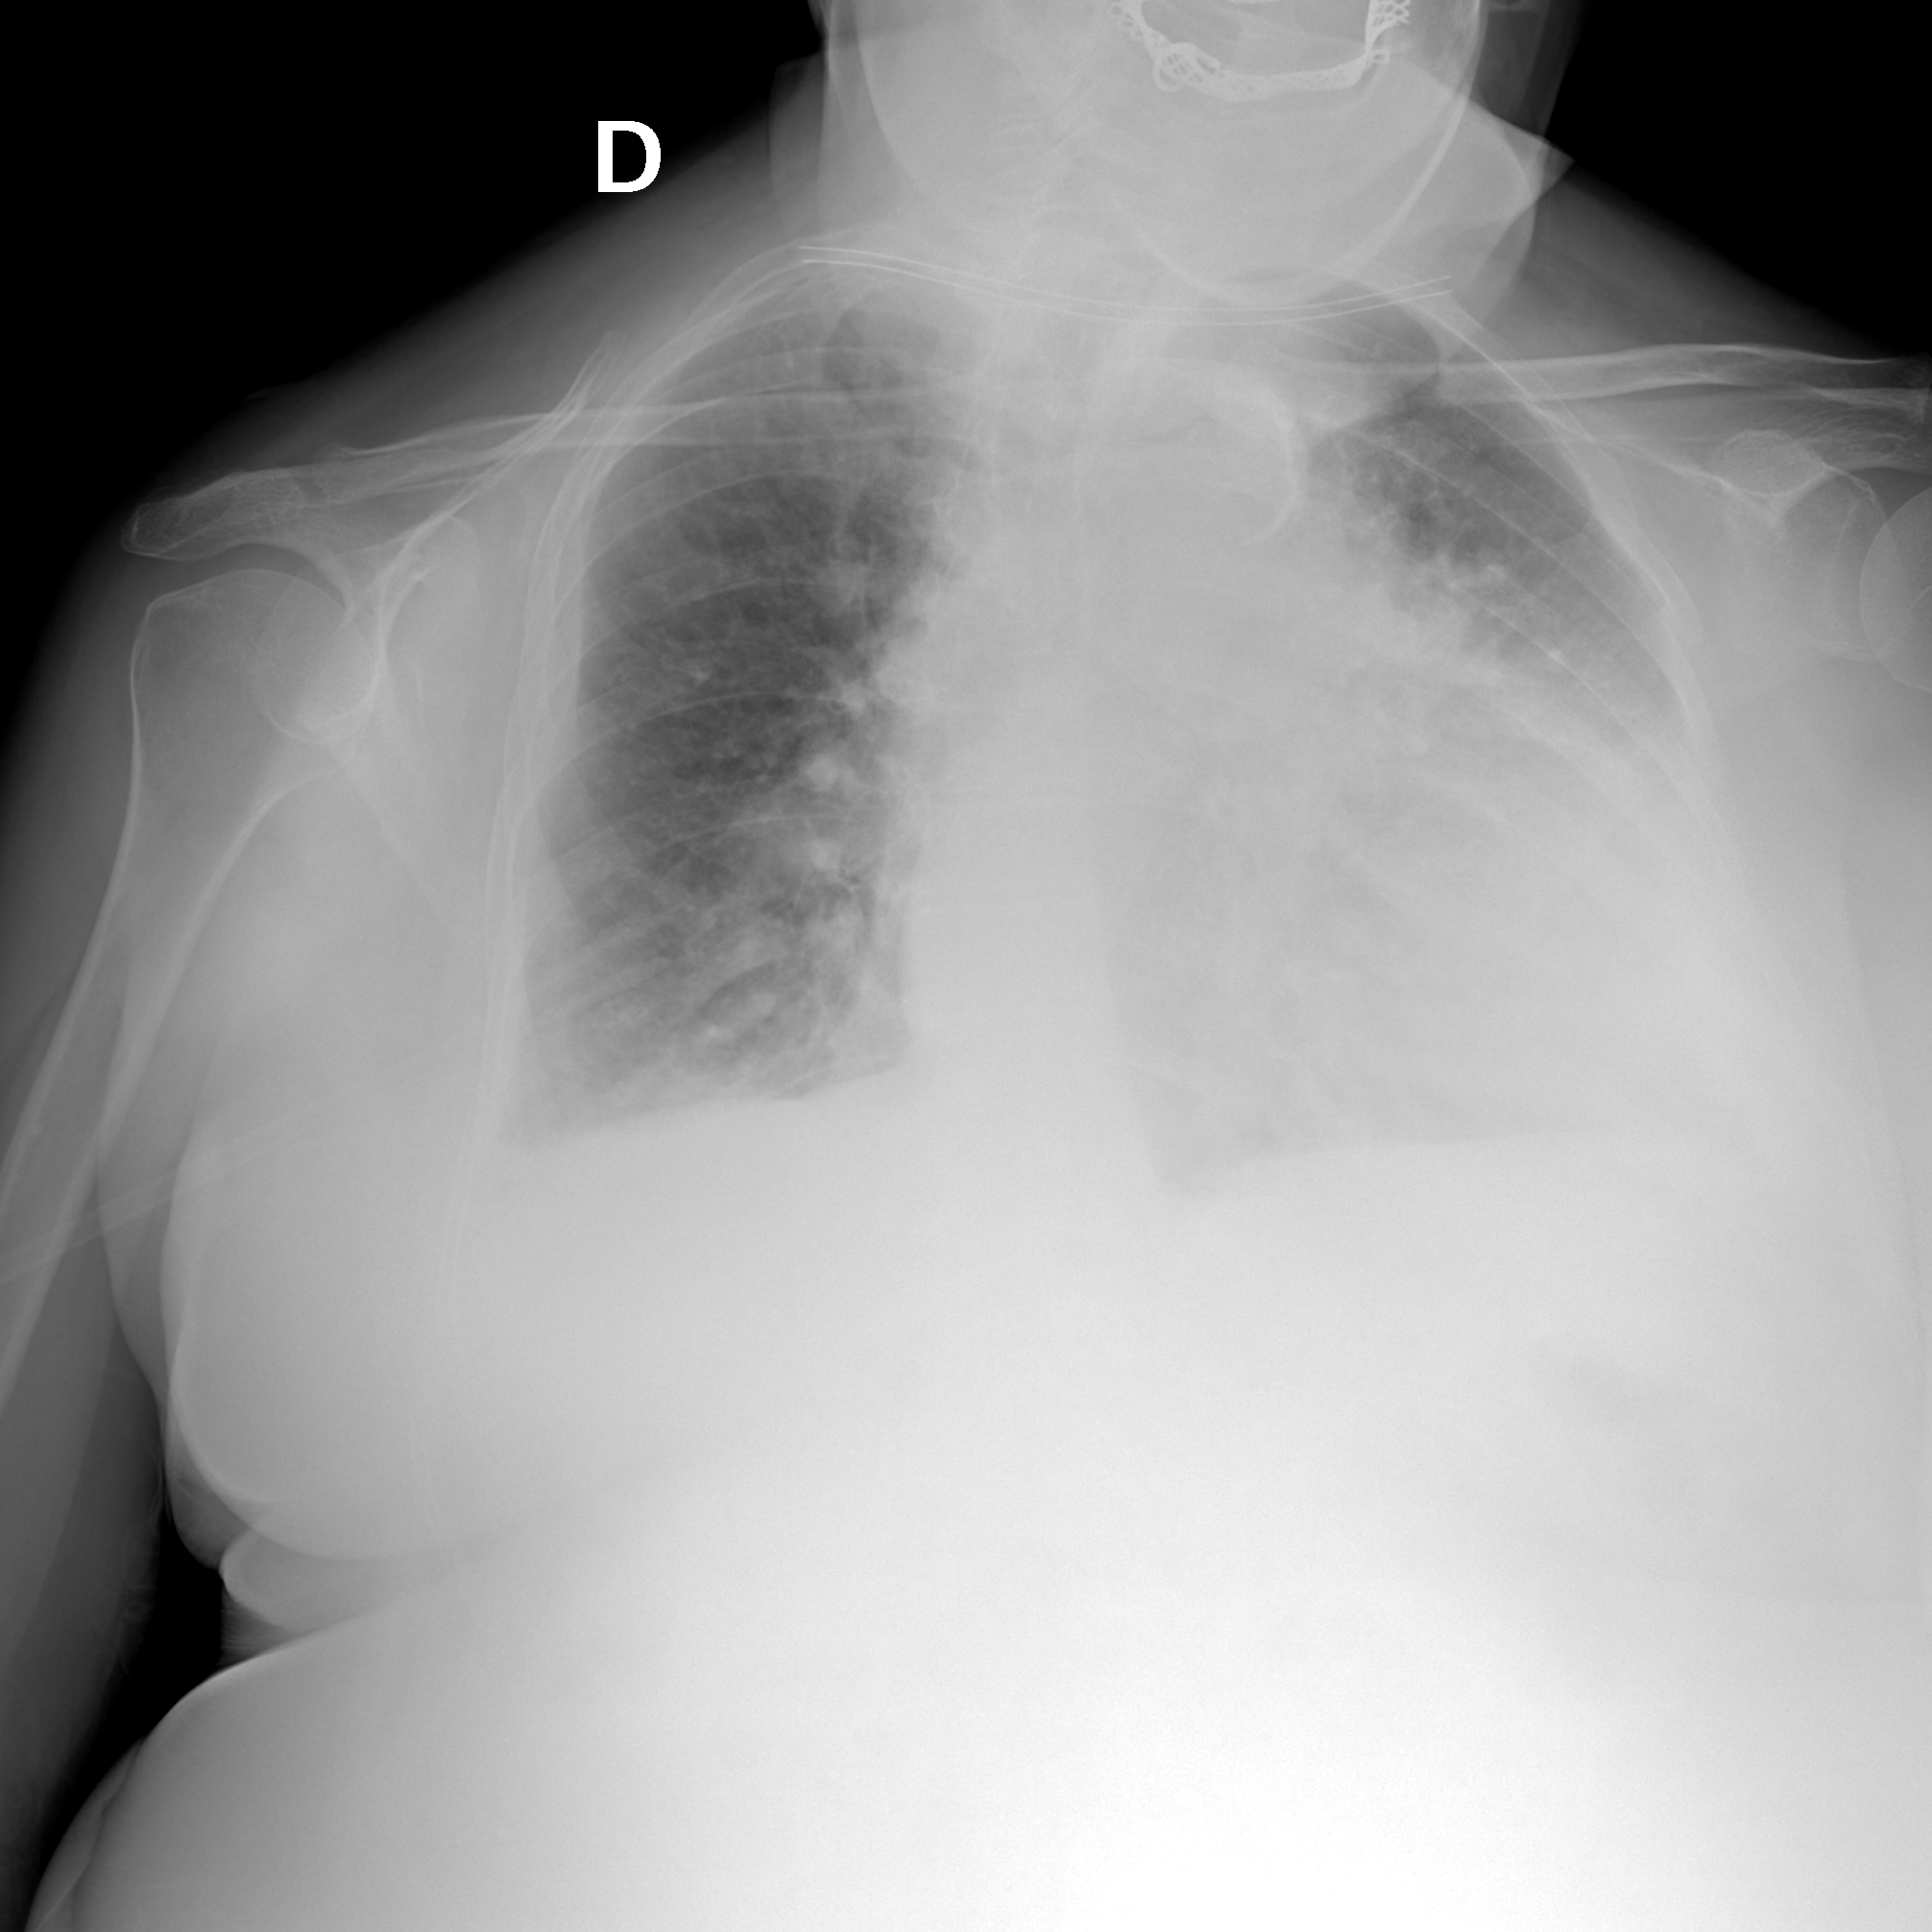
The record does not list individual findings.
Examination: chest radiograph, single anteroposterior (AP) view.
A nasopharyngeal swab confirmed SARS-CoV-2 infection in this patient.